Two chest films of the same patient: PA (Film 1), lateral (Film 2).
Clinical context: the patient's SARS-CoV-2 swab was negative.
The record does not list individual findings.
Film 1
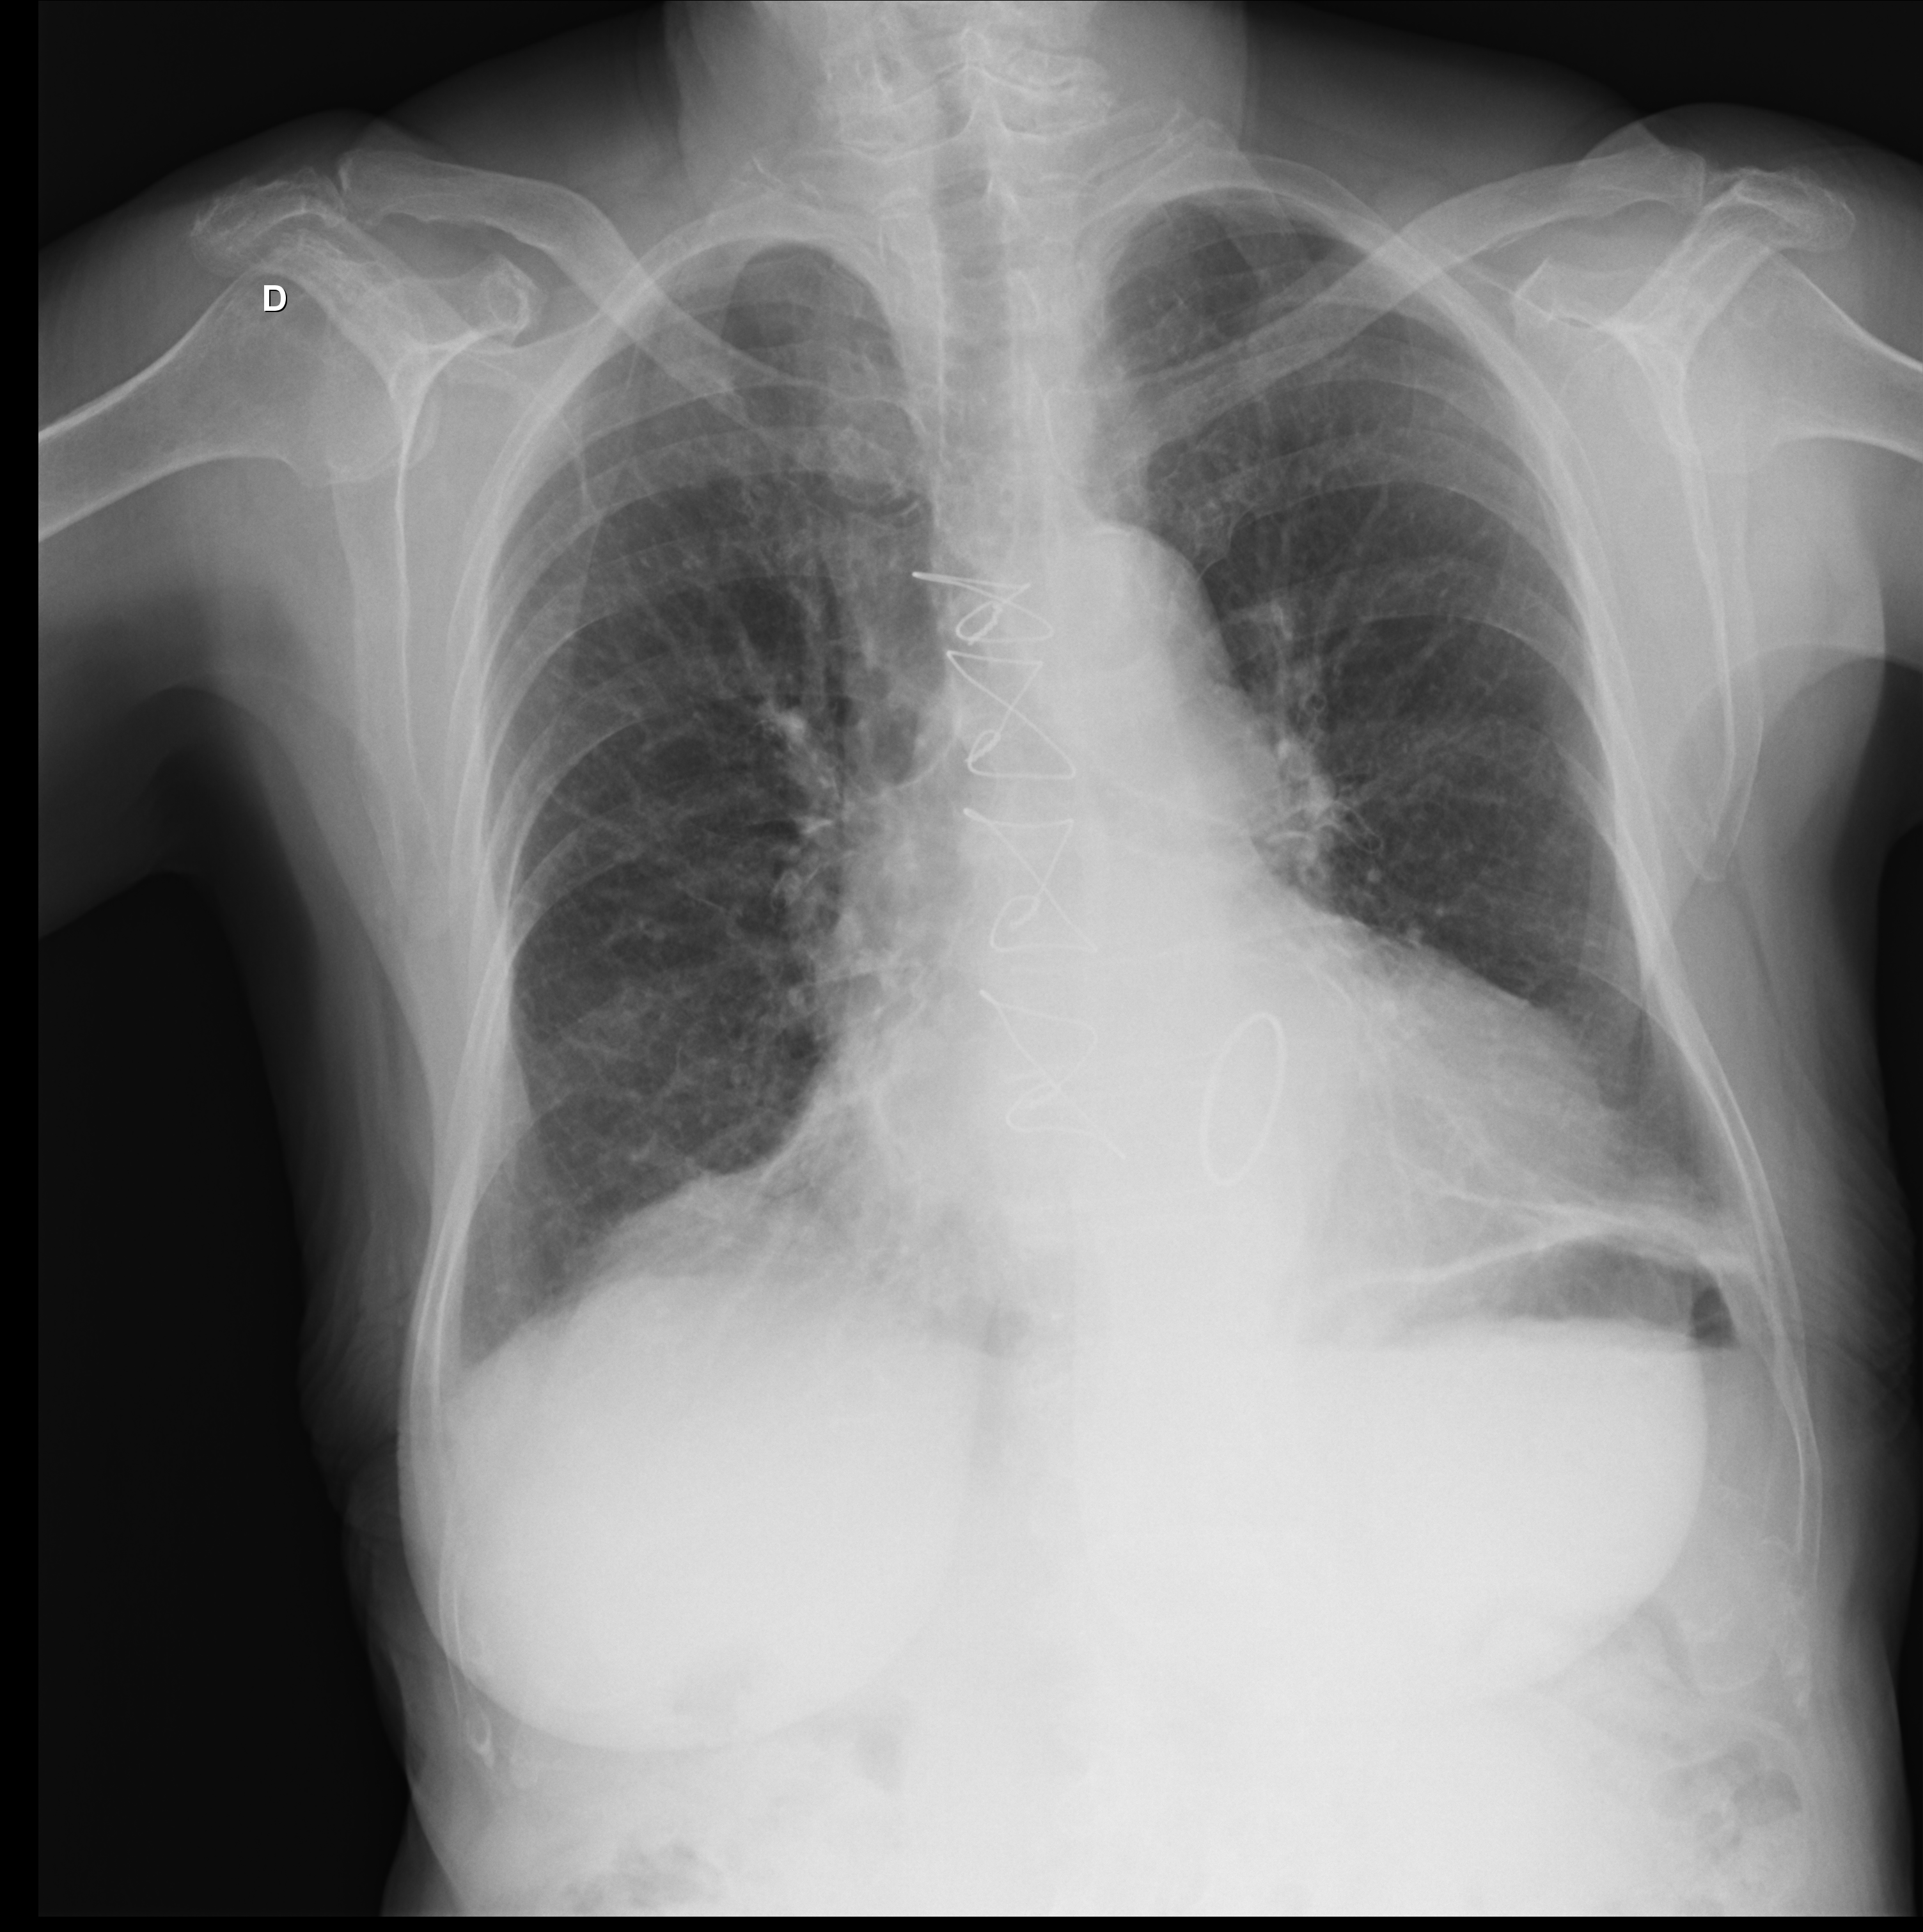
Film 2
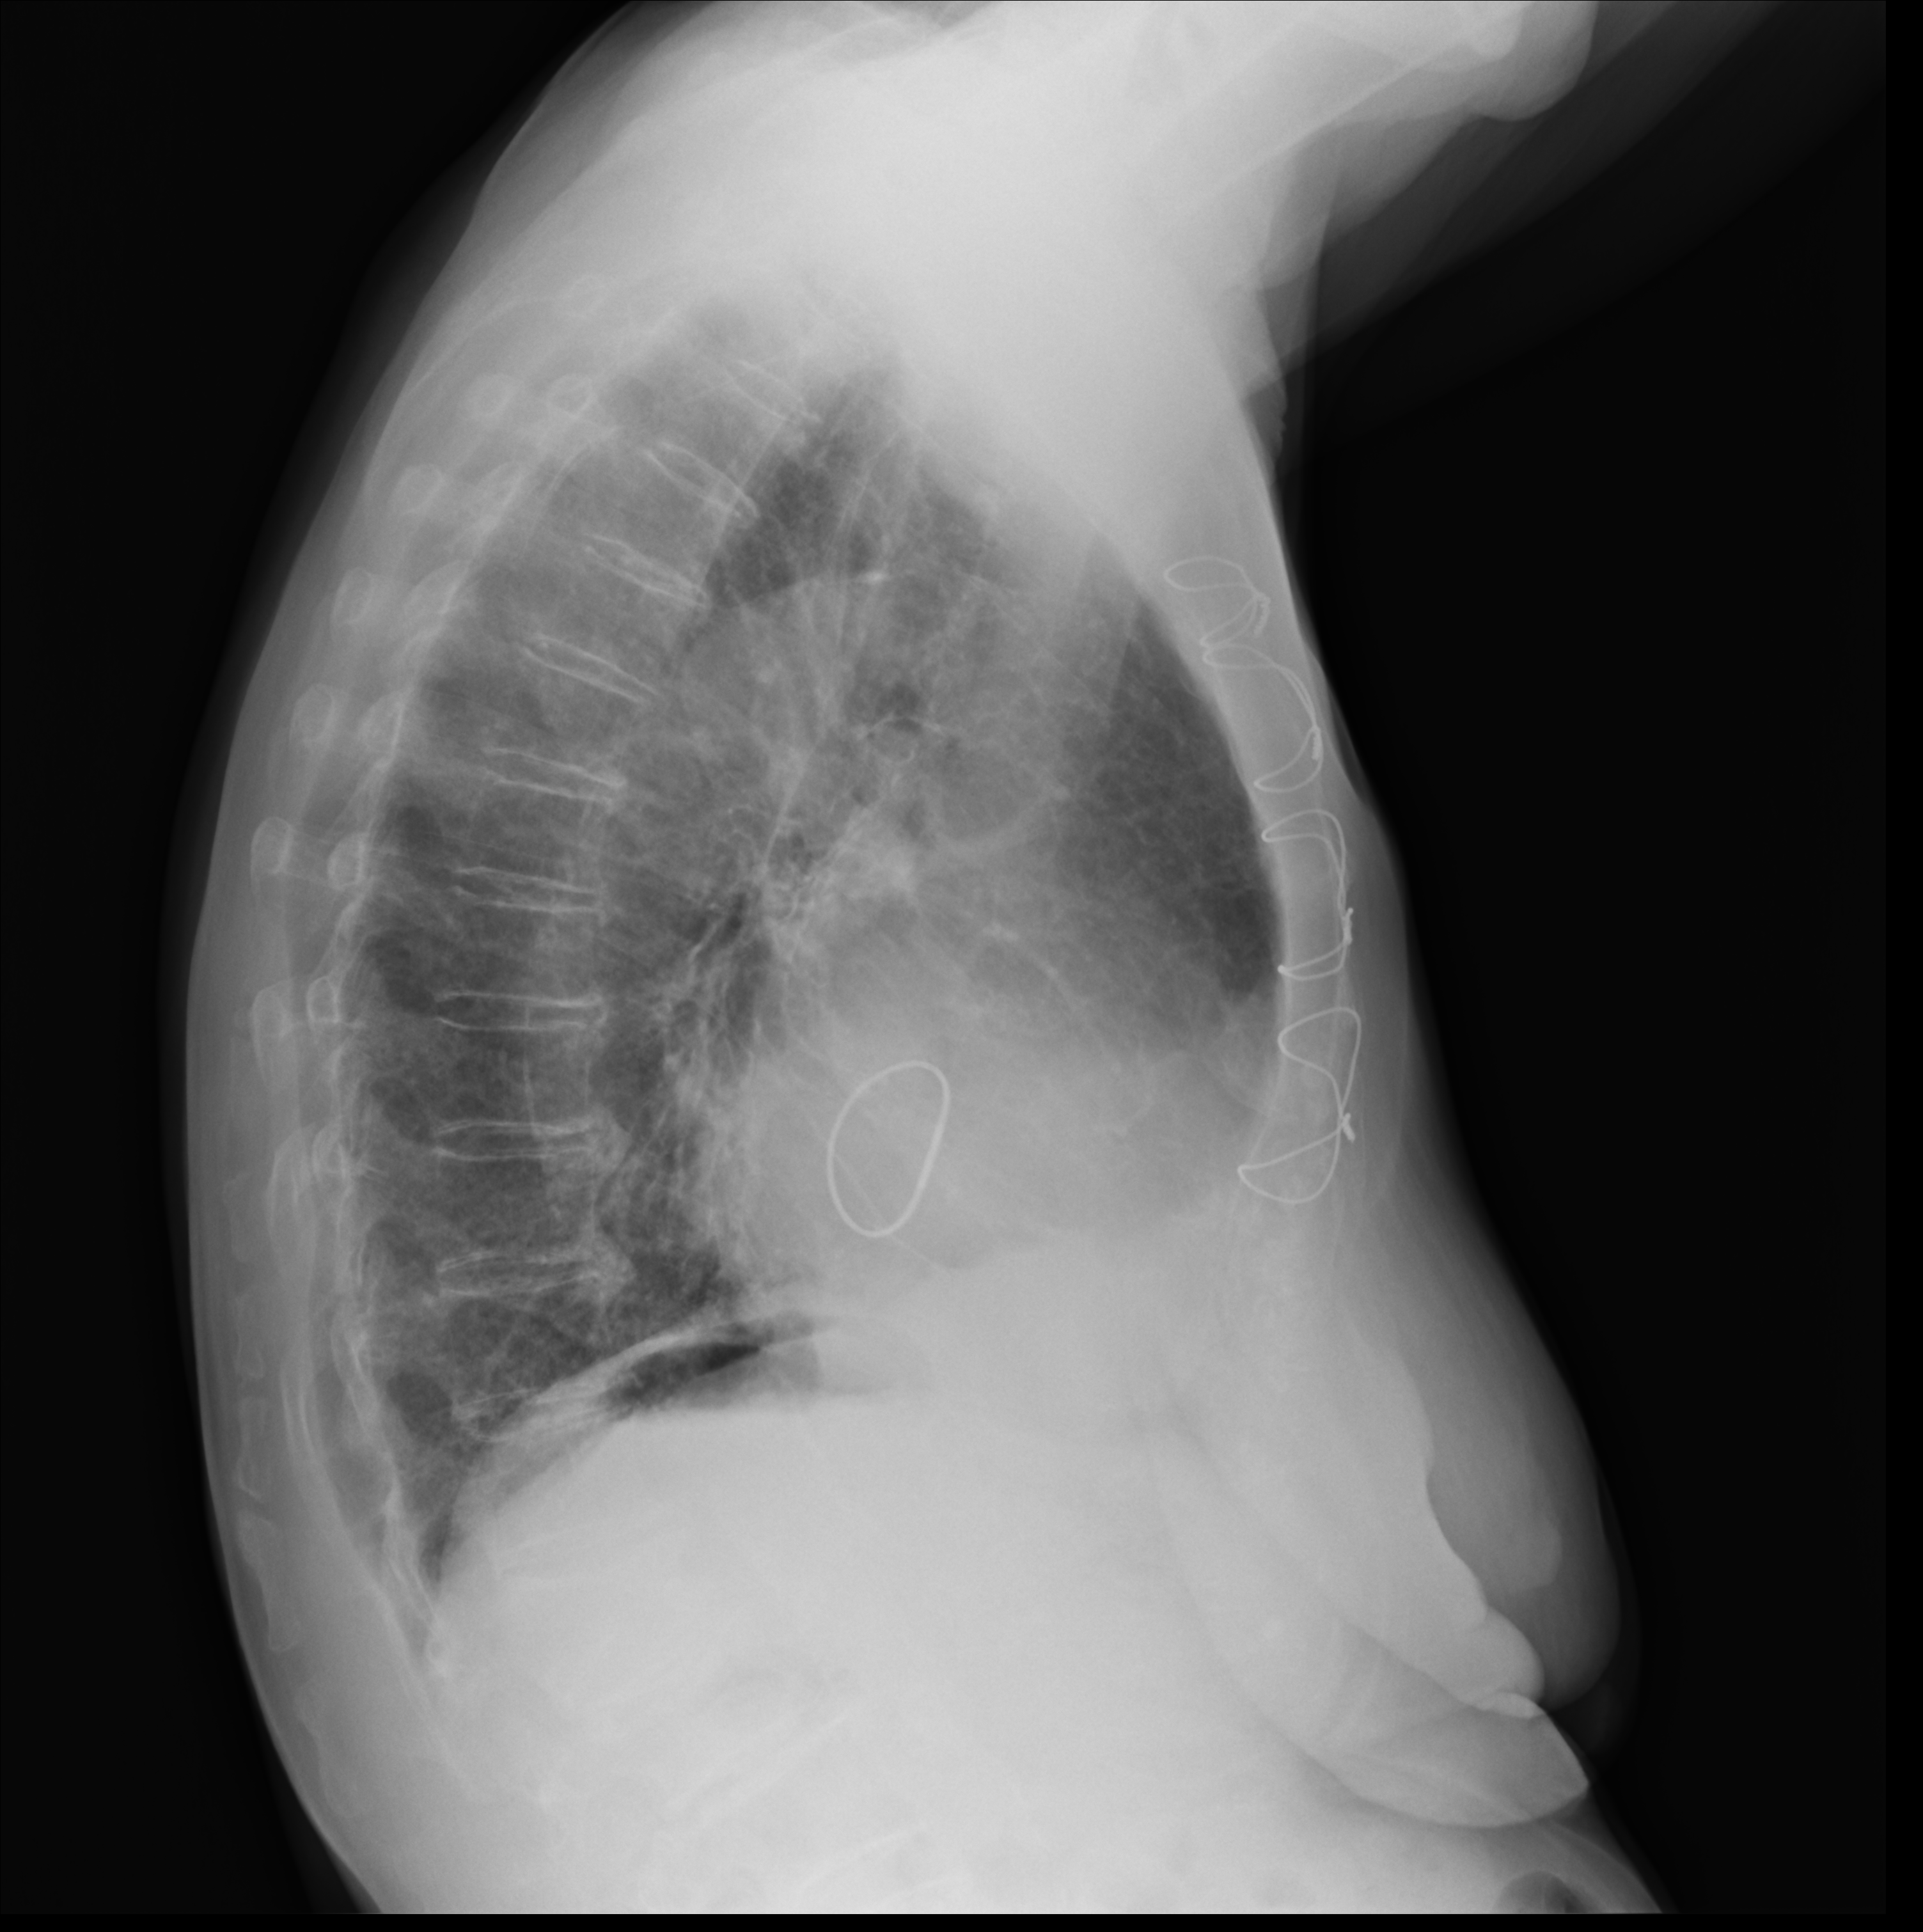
The examination was classed as showing a radiological finding.